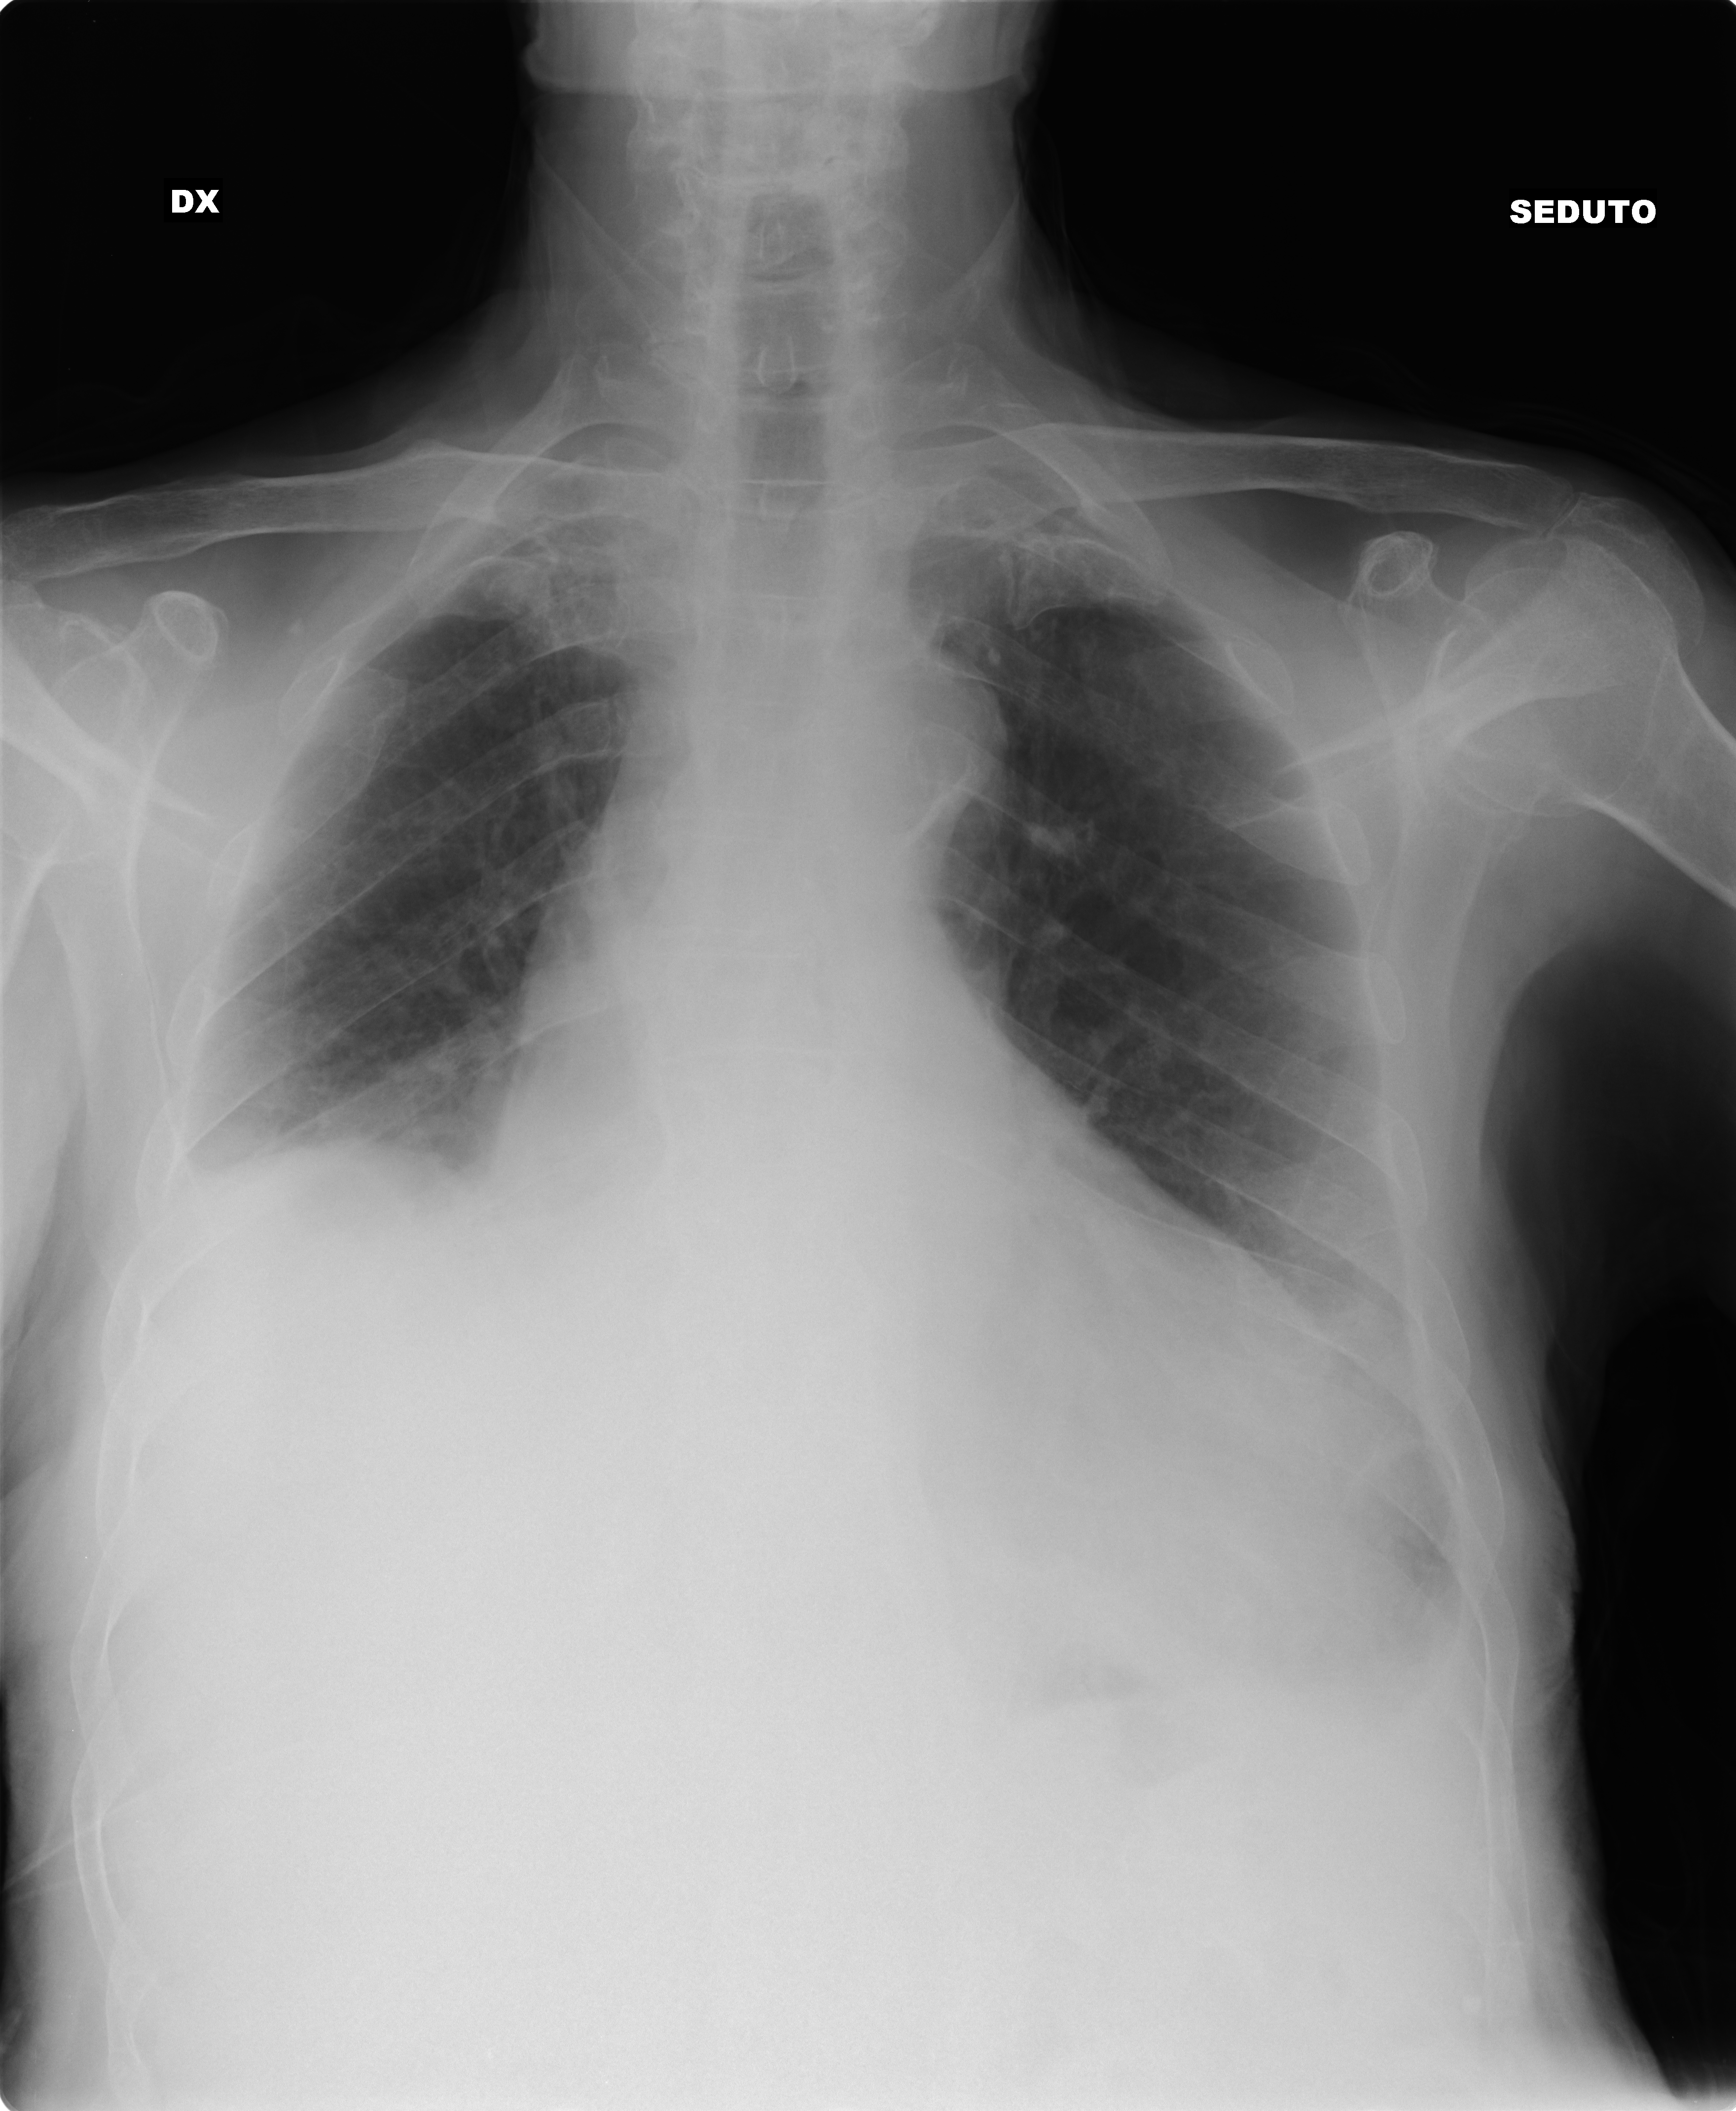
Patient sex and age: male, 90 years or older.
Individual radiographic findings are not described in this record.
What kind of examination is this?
Examination: chest radiograph.
The nasopharyngeal swab was negative for SARS-CoV-2.